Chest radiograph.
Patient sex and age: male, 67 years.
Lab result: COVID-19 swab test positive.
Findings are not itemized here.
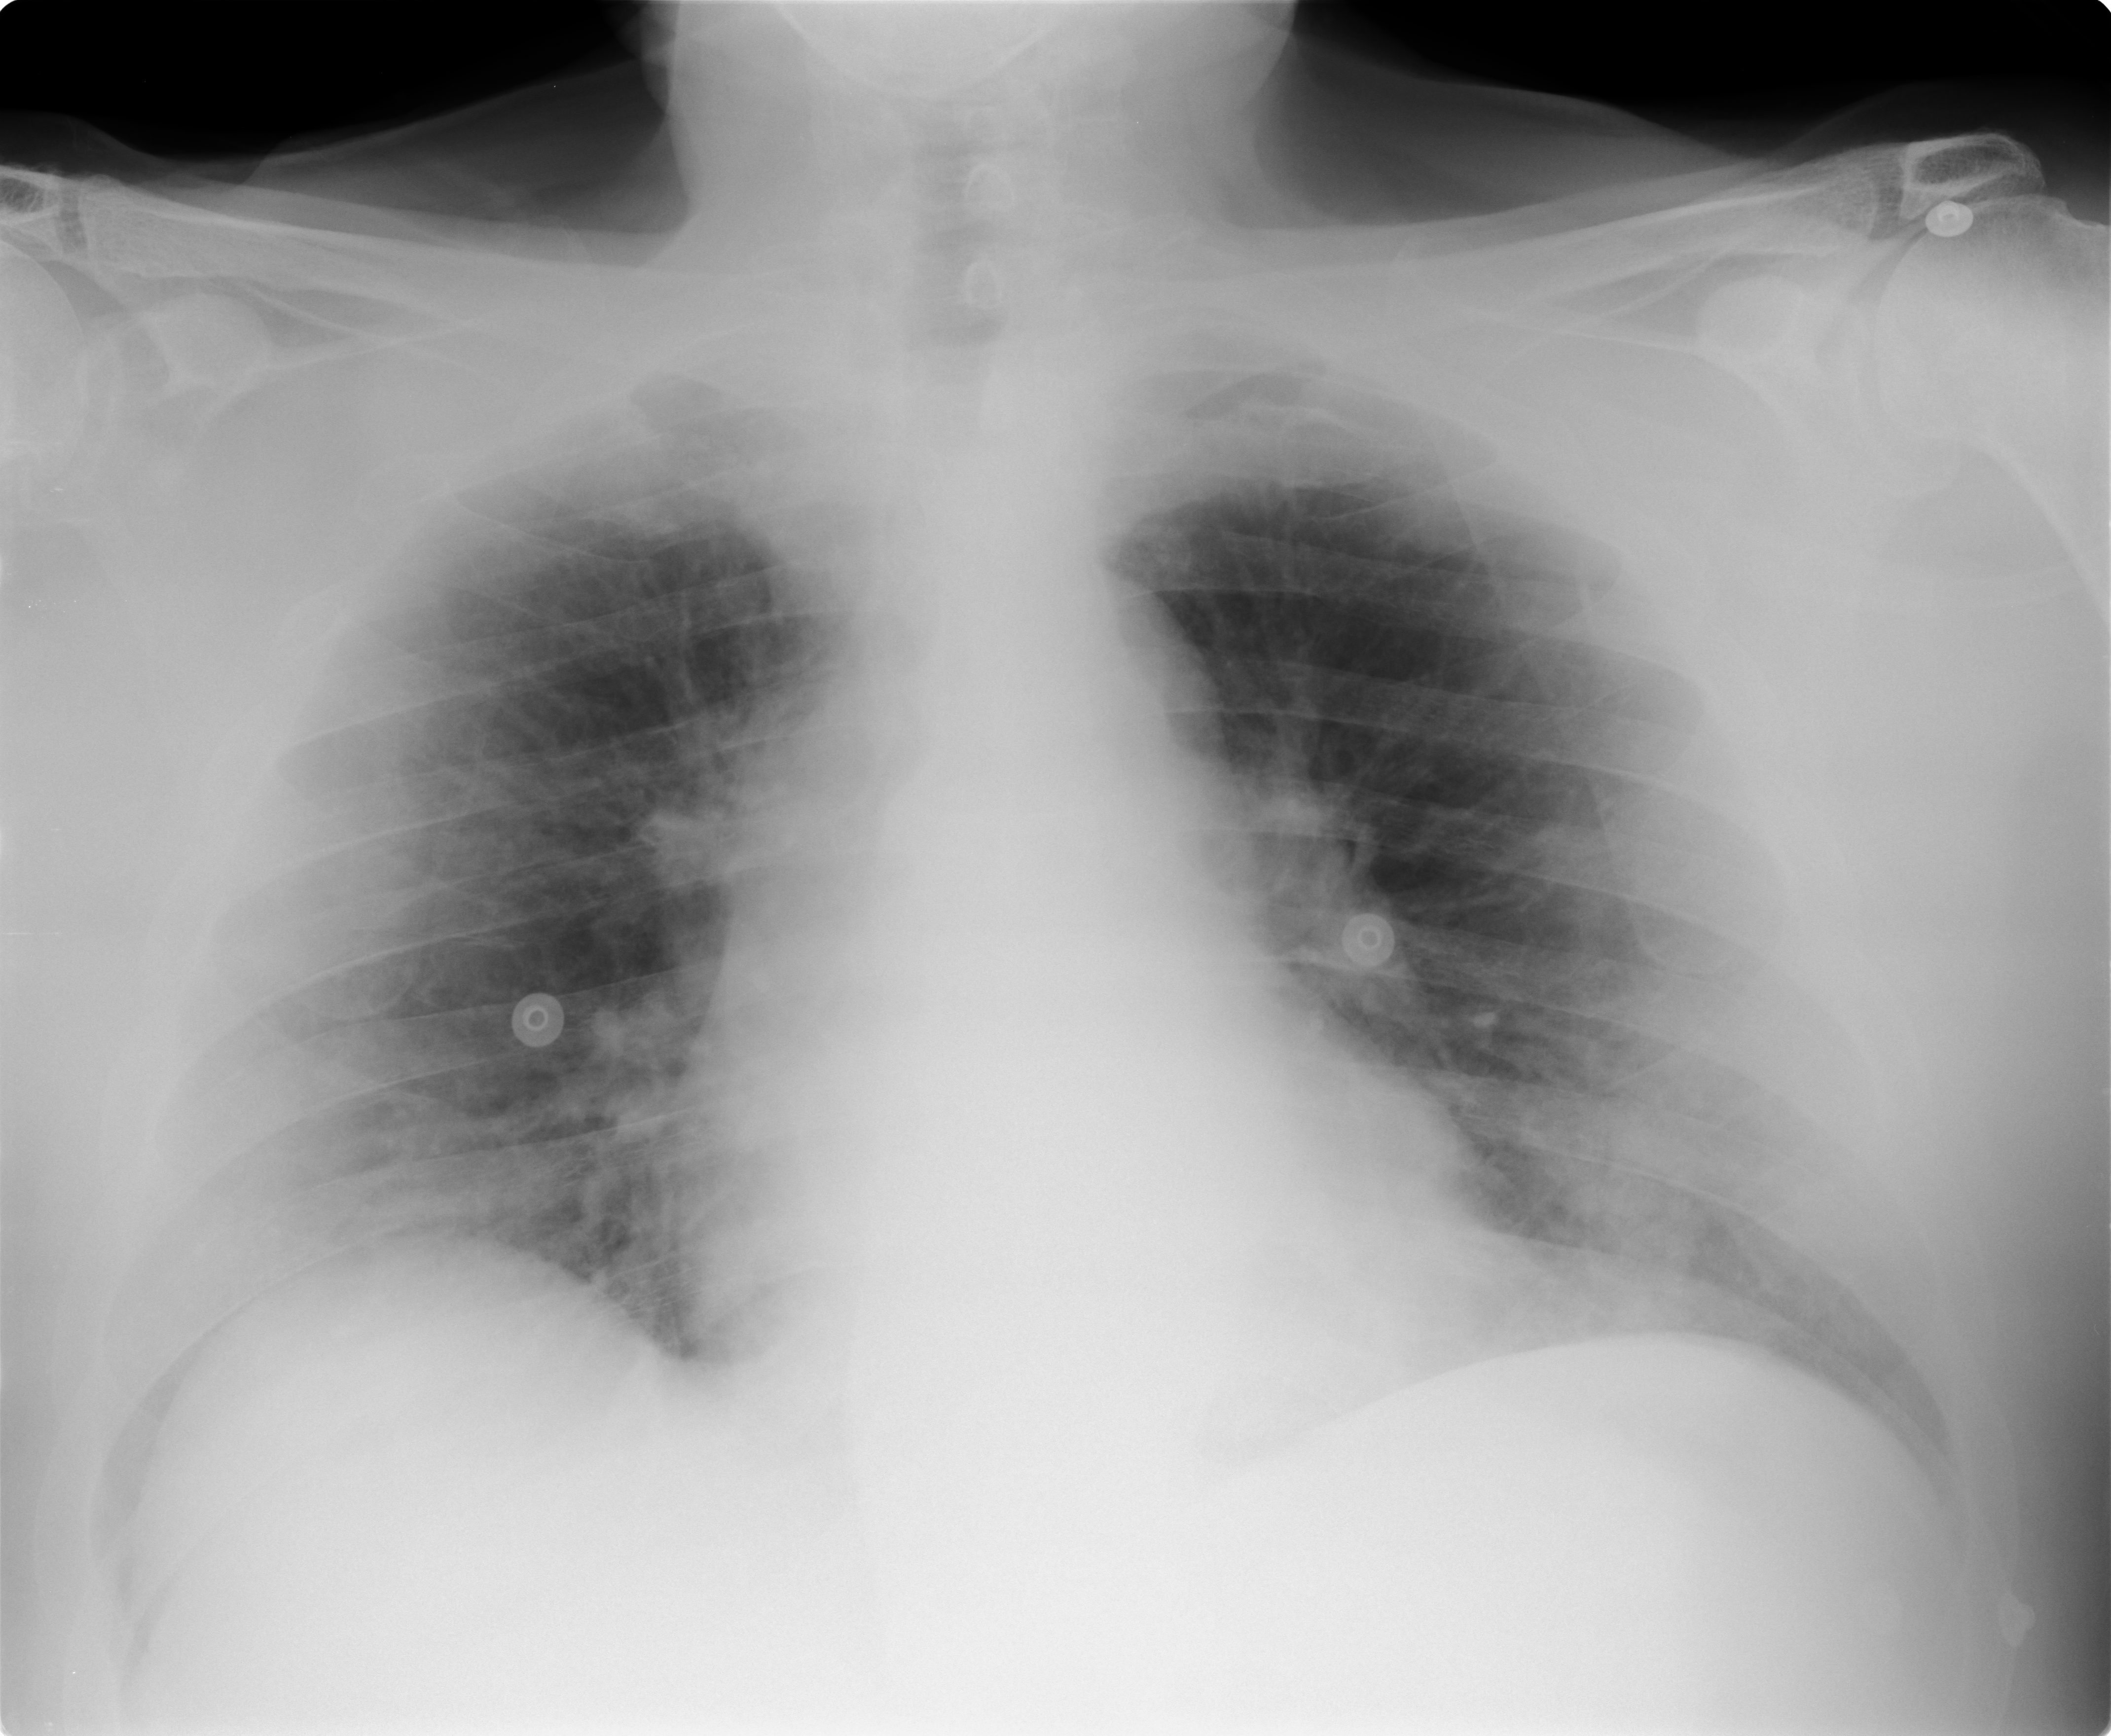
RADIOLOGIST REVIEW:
Abnormal finding present.